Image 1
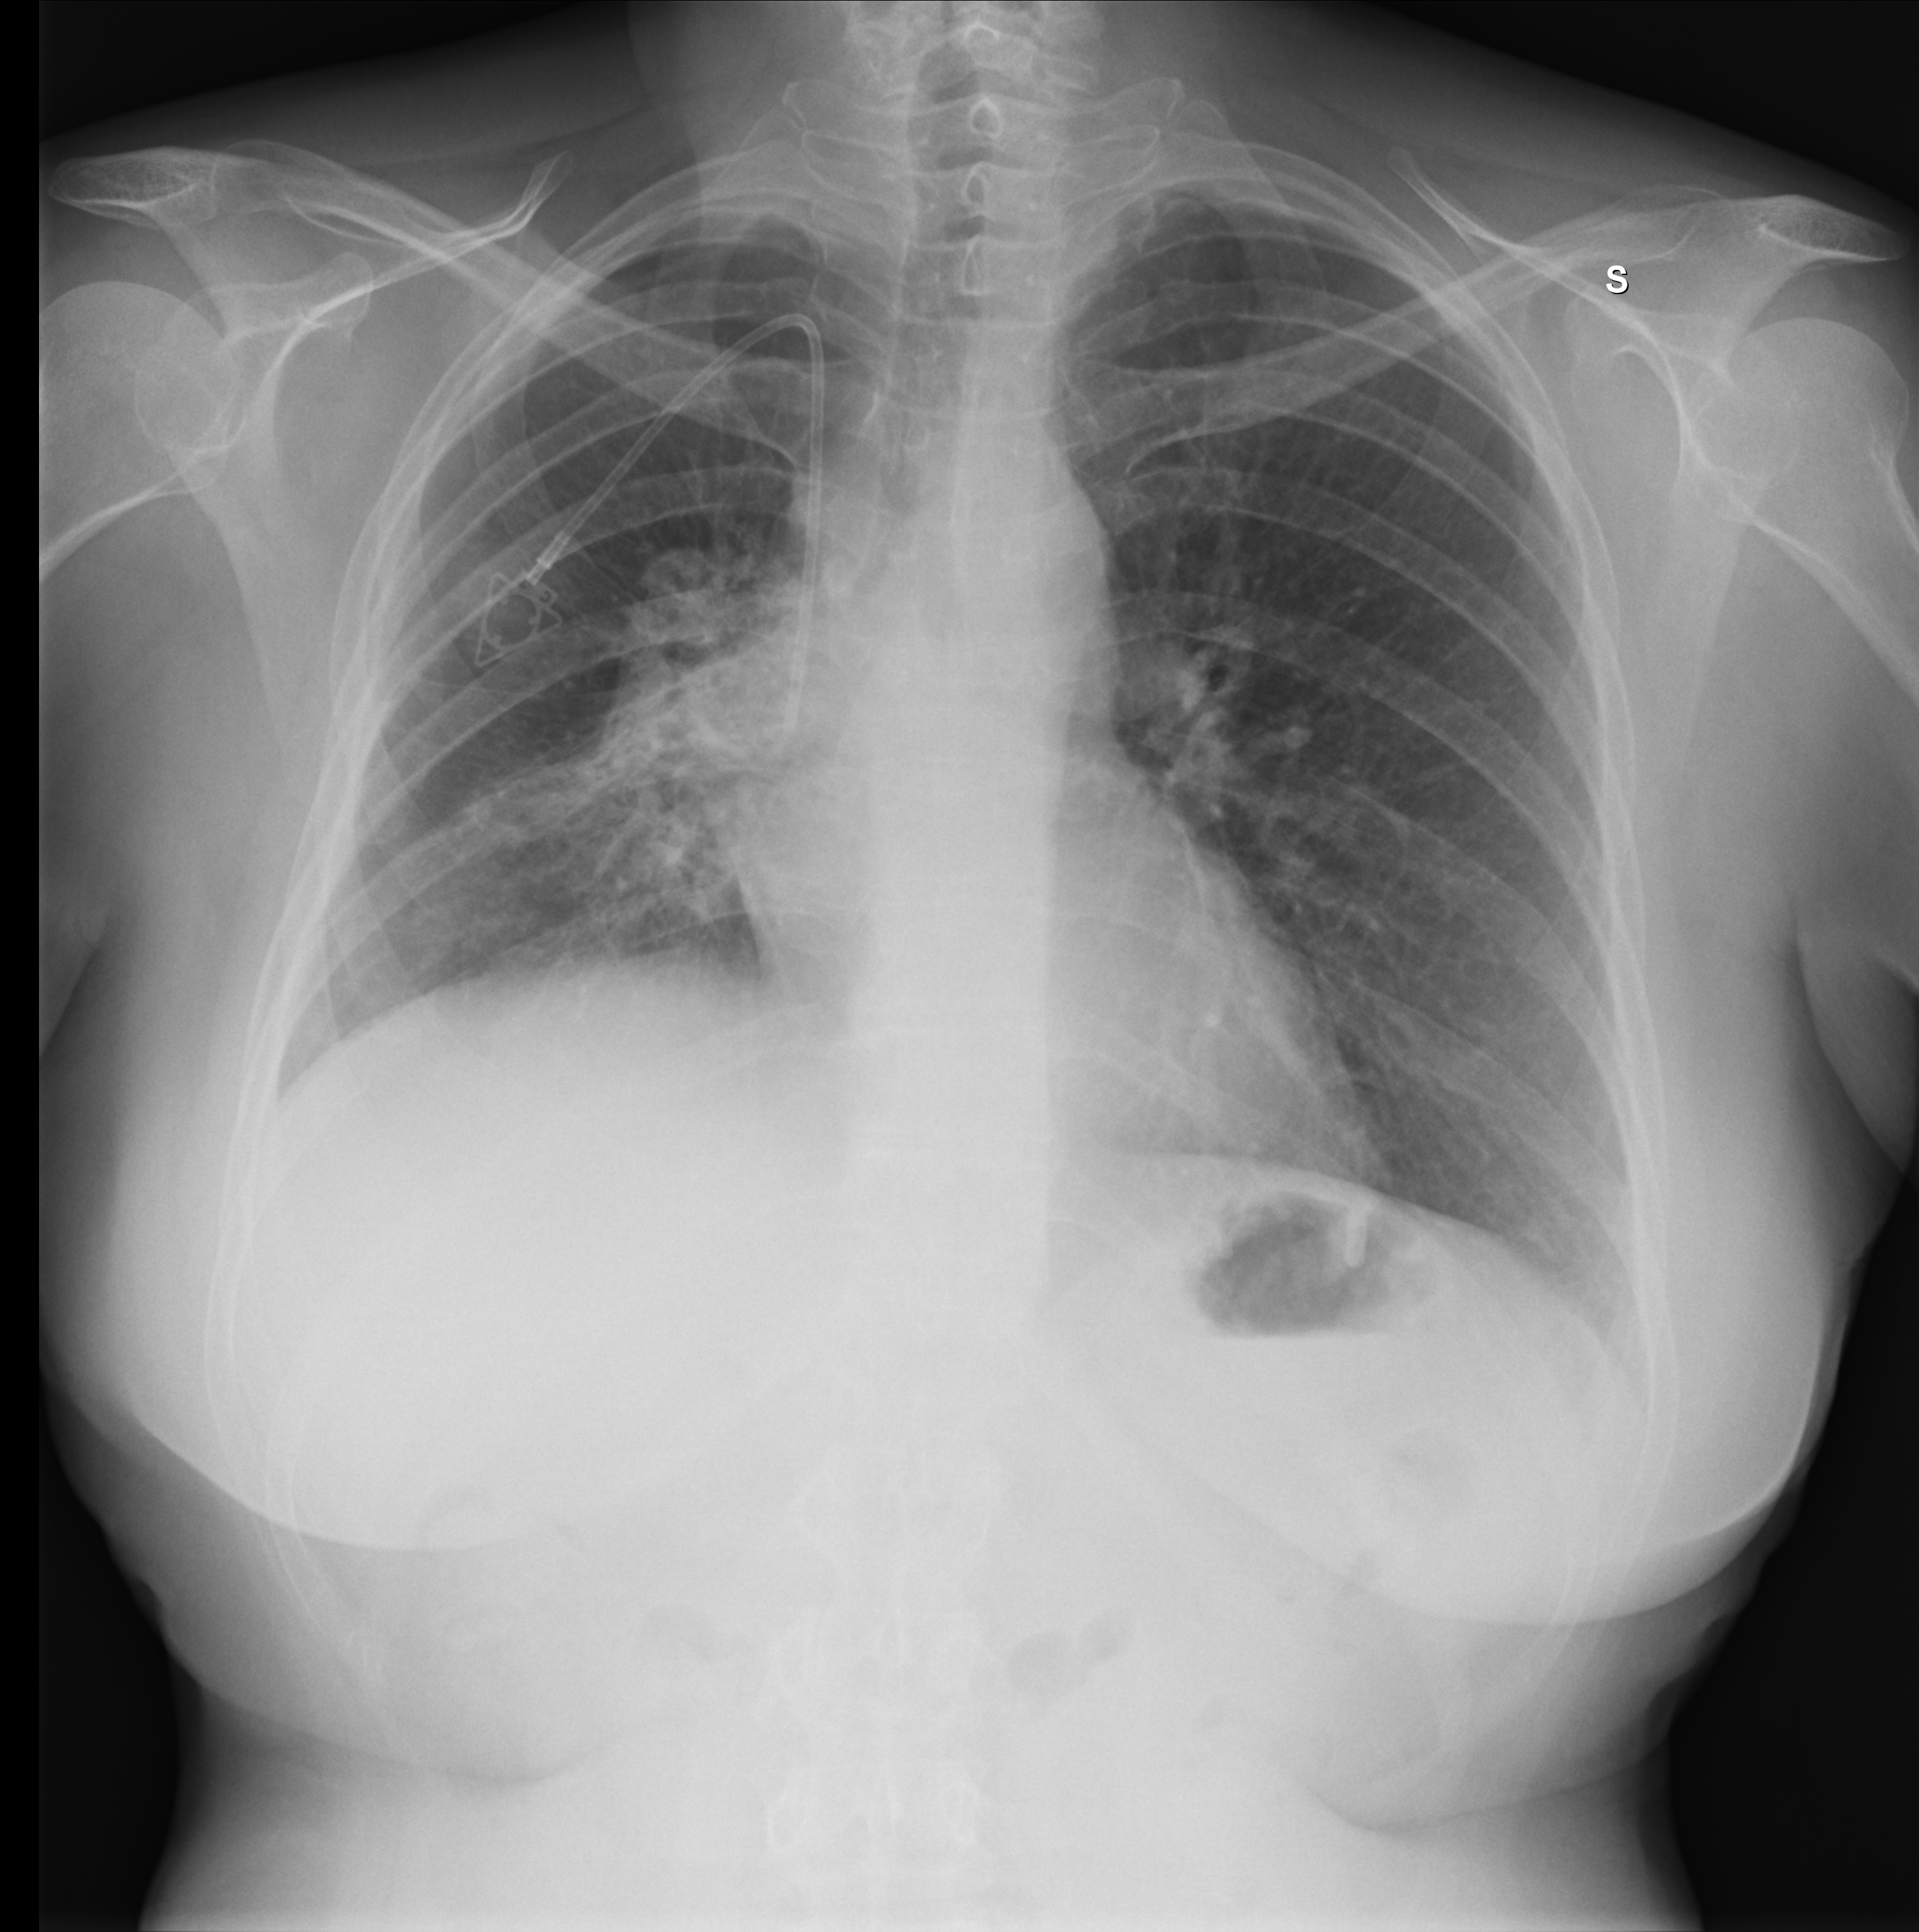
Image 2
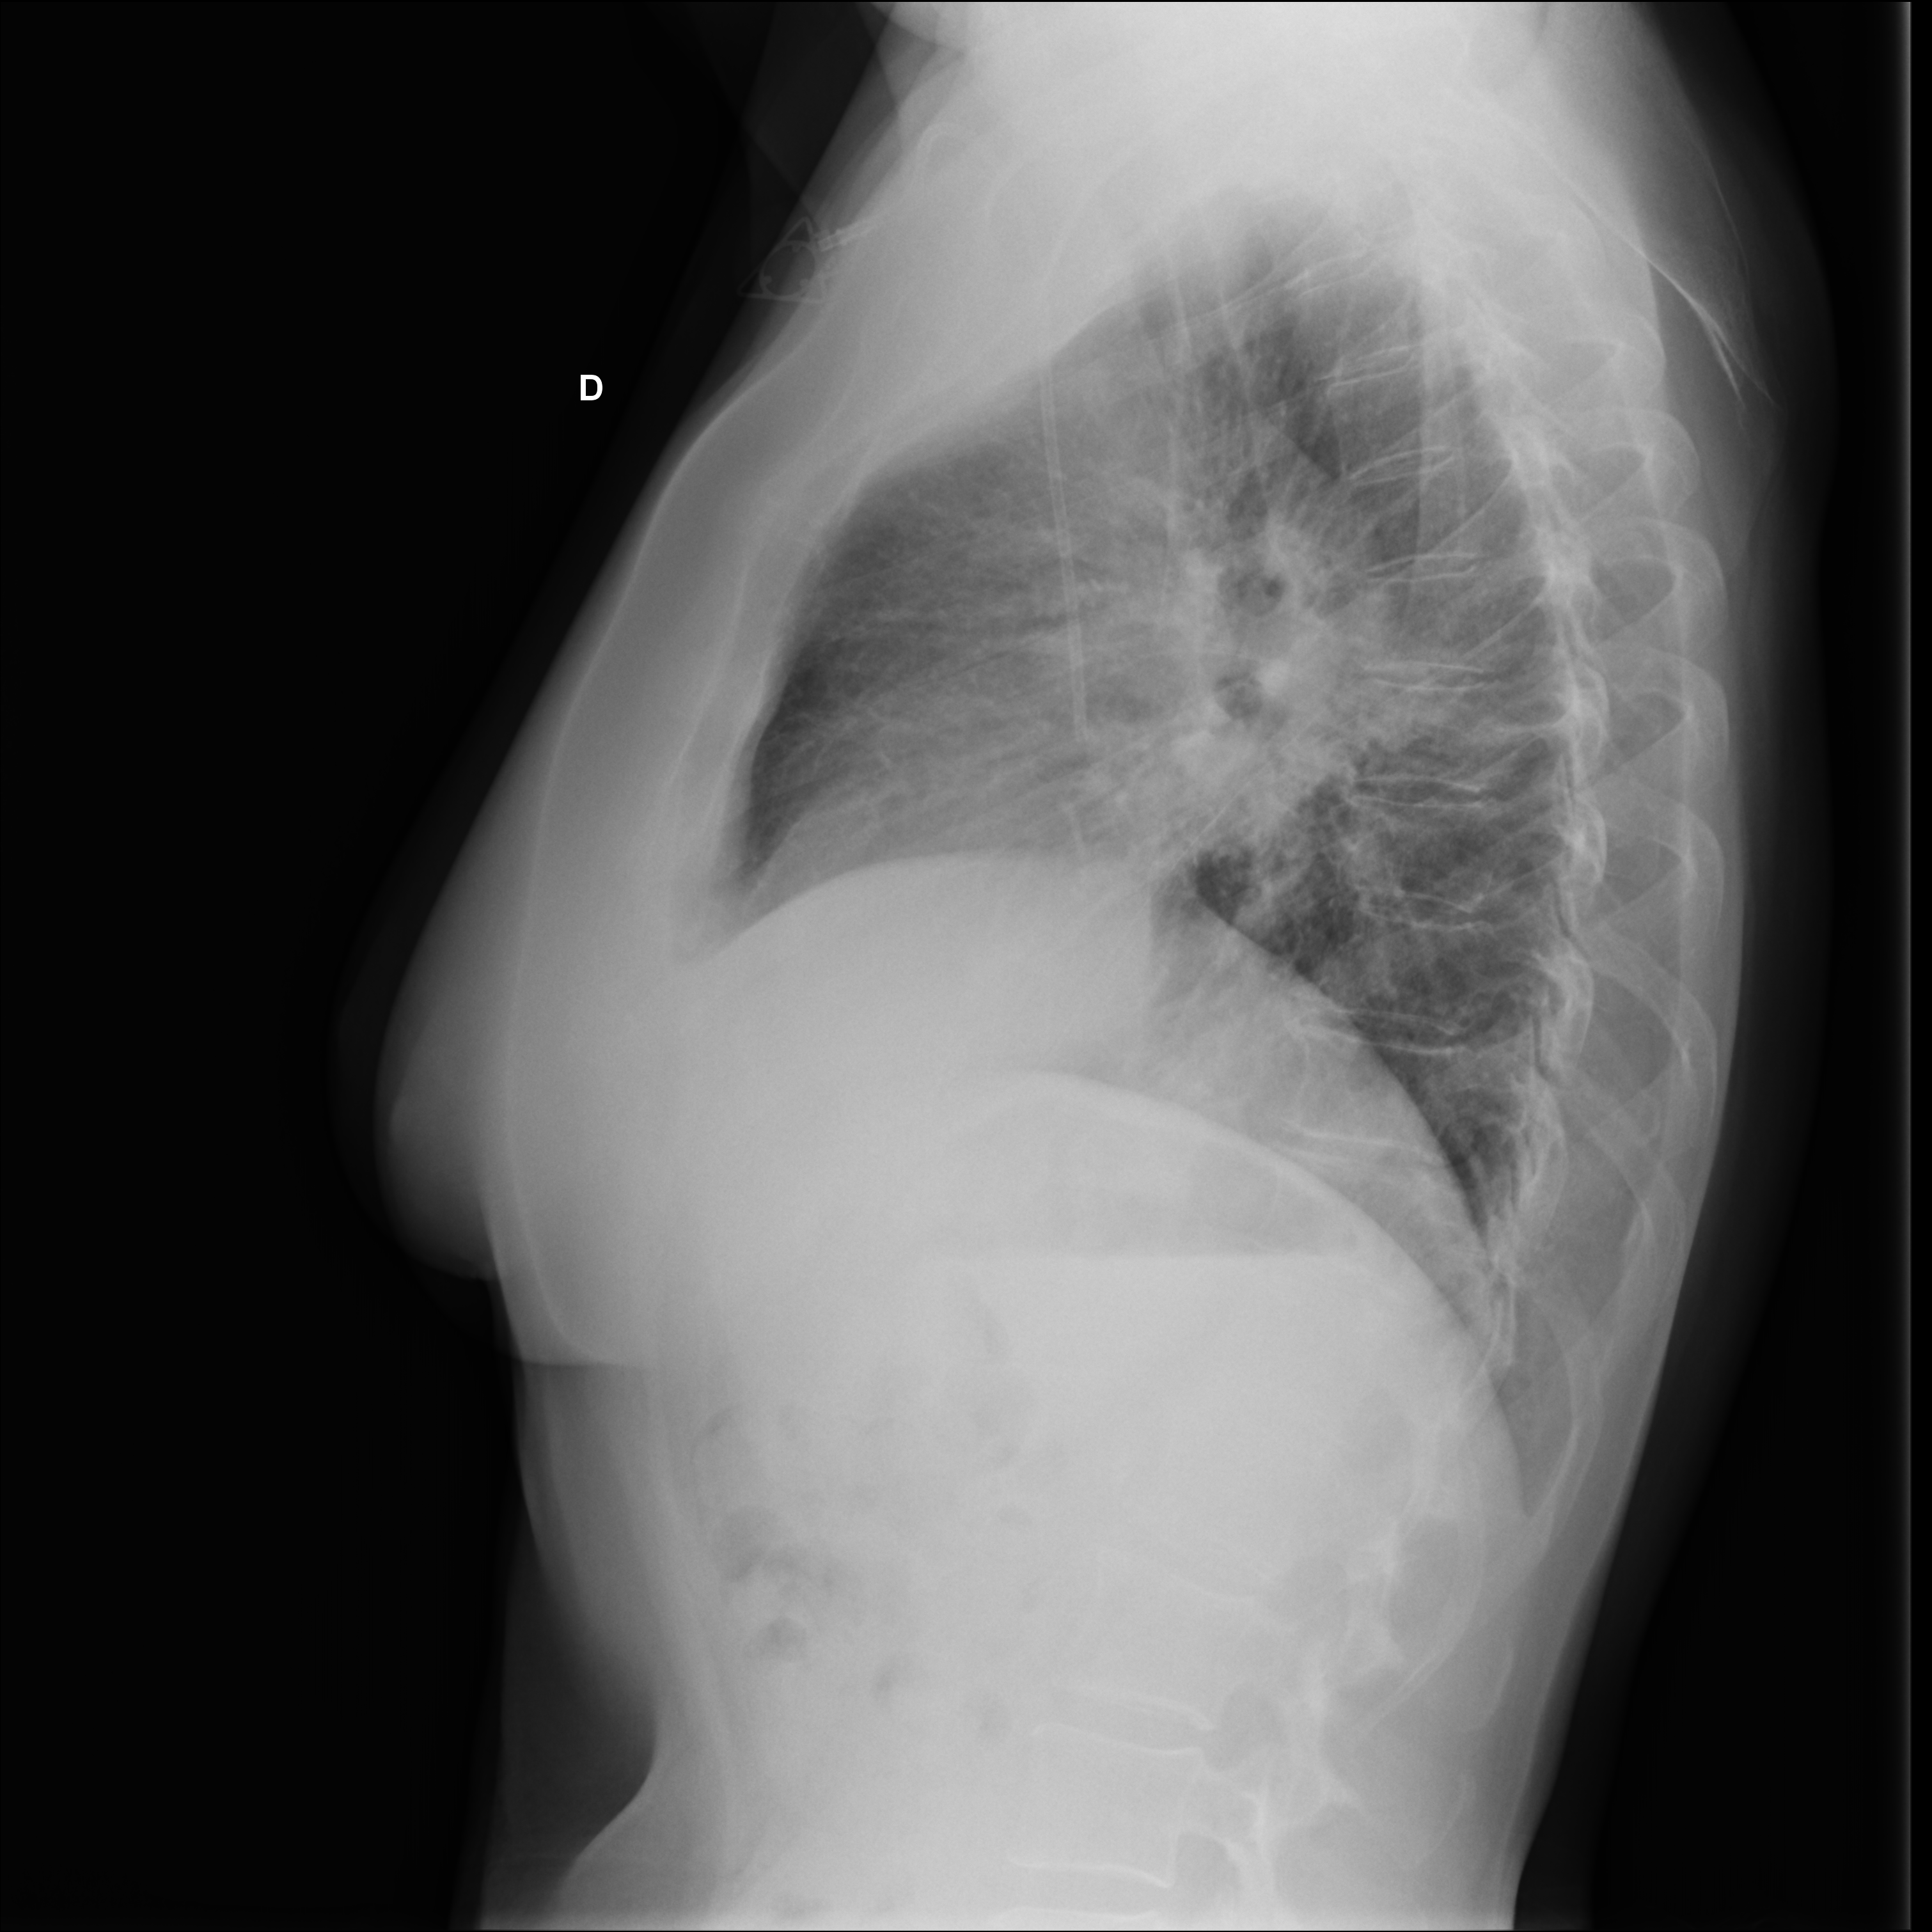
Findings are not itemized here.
Examination: chest radiography. Views: PA (Image 1), lateral (Image 2).
Laboratory testing of a nasopharyngeal swab was negative for SARS-CoV-2.
The examination was classed as showing a radiological finding.